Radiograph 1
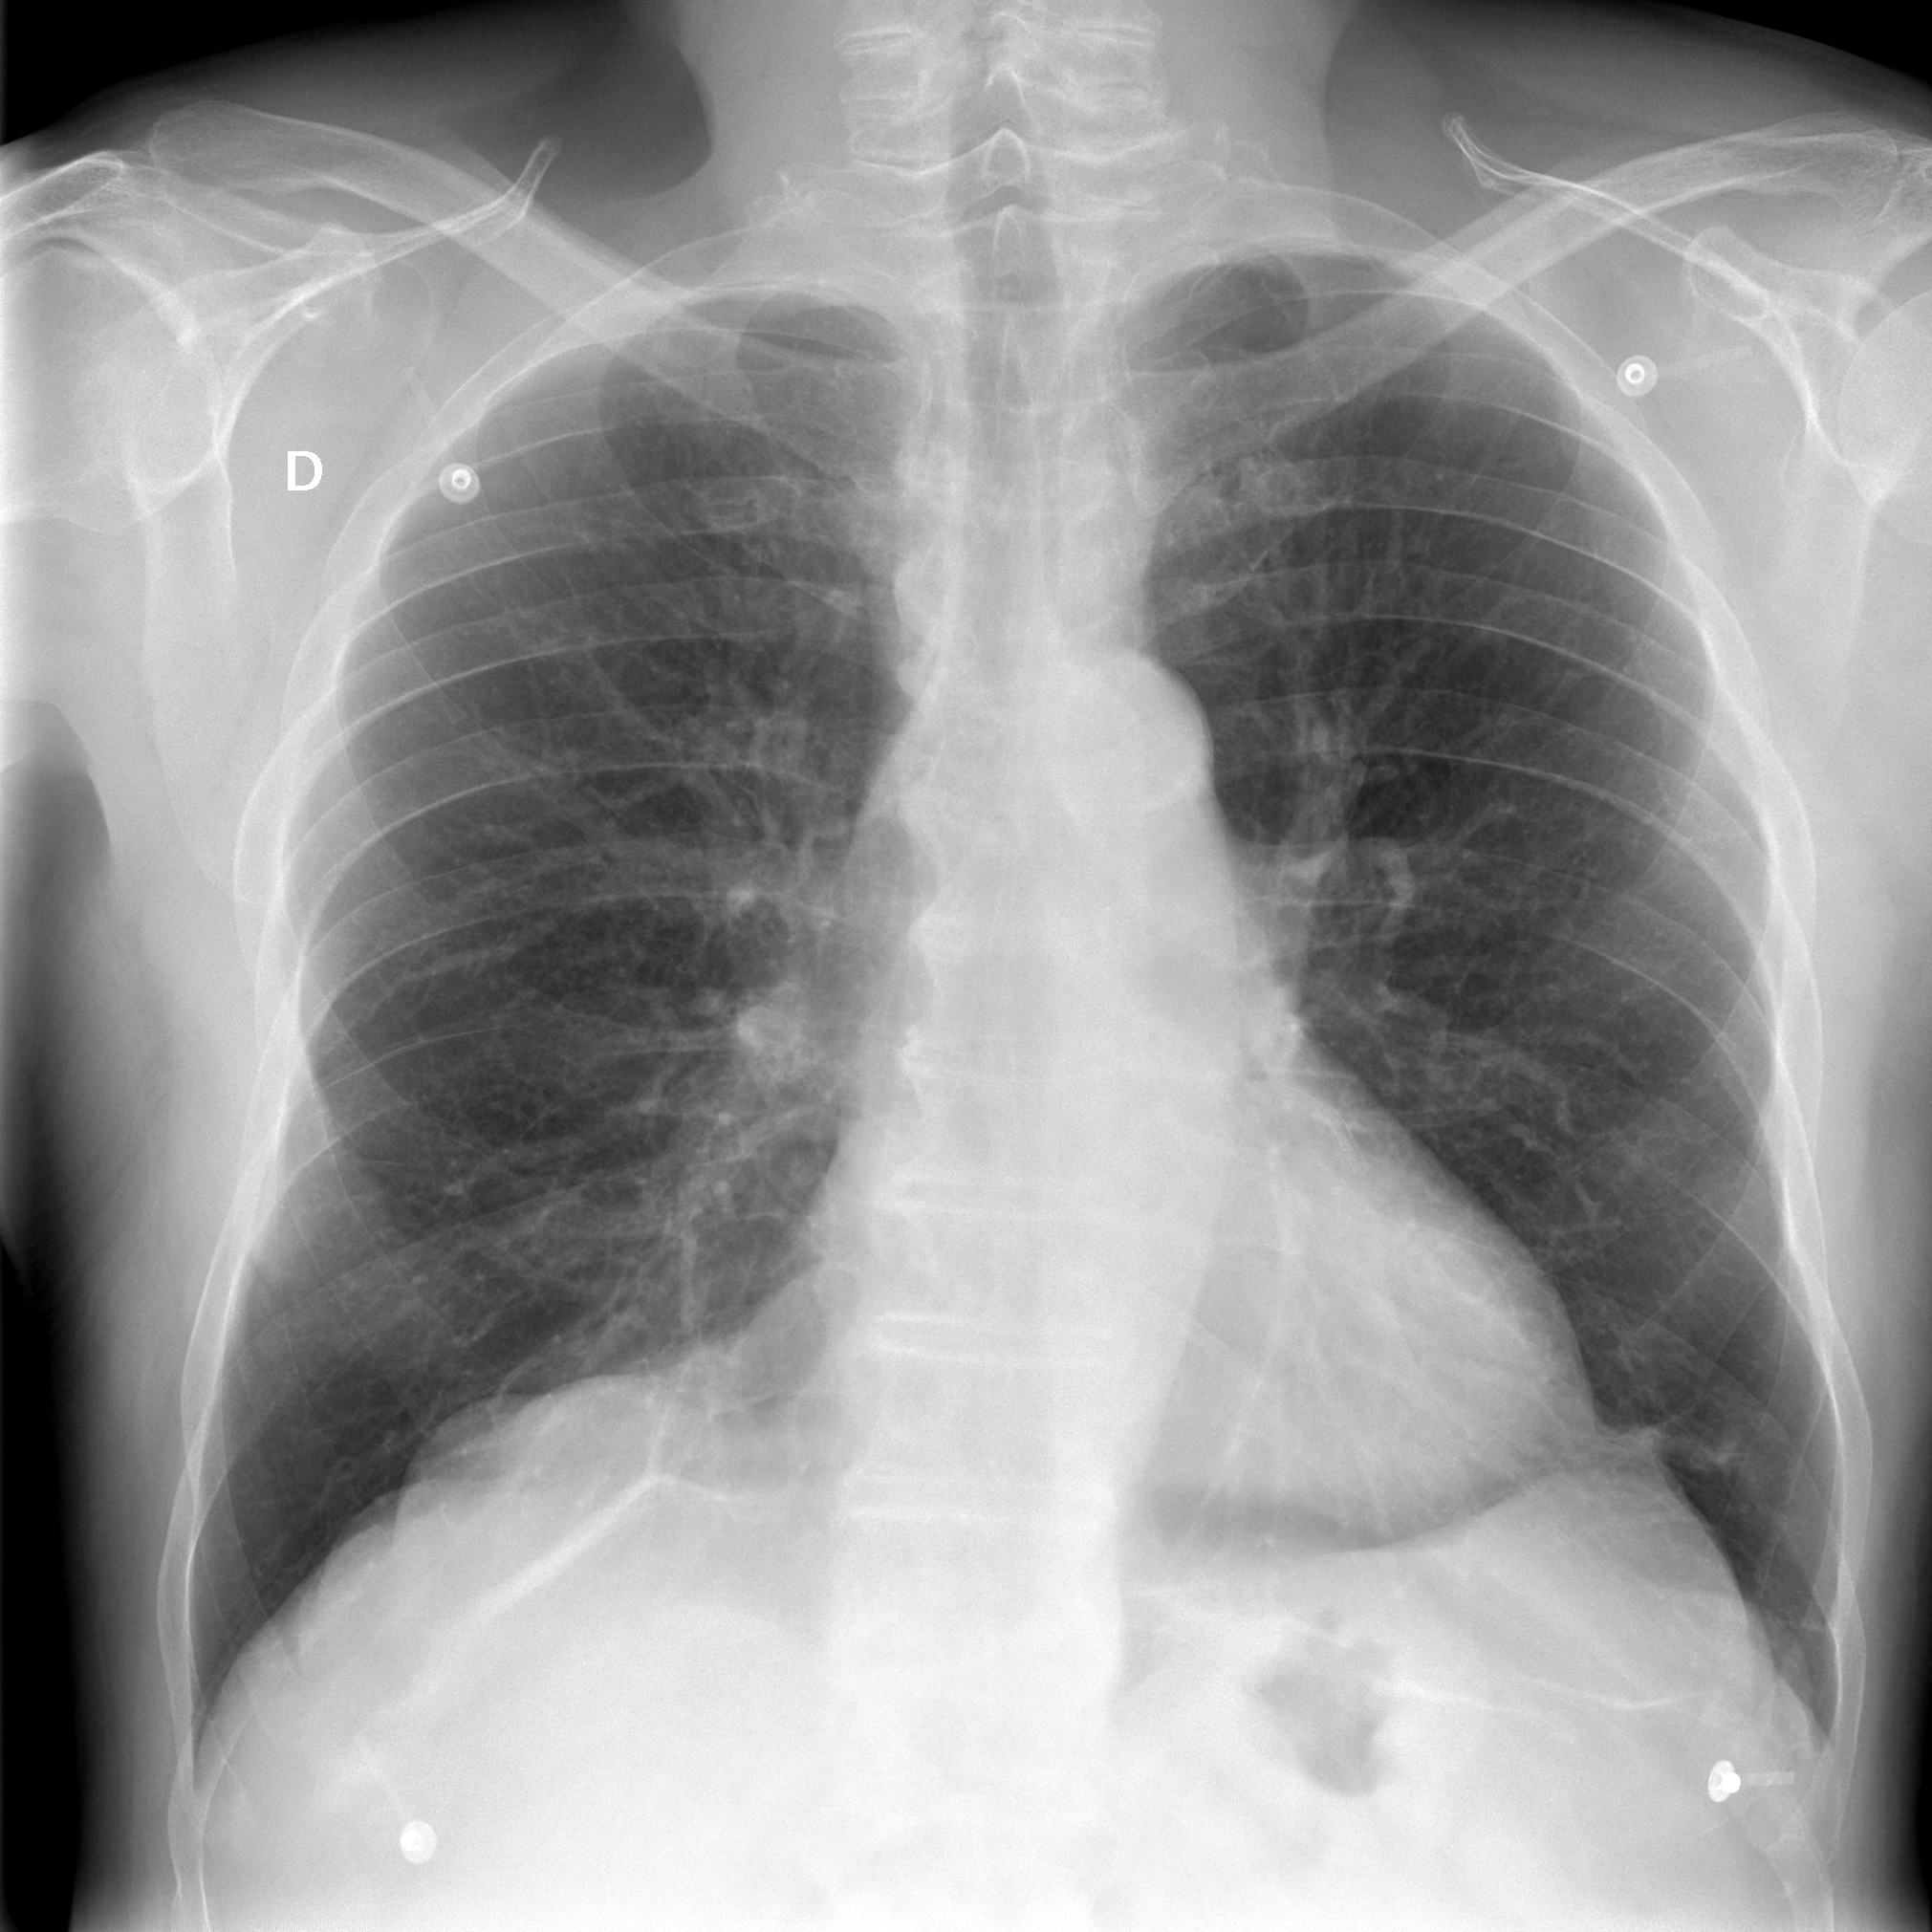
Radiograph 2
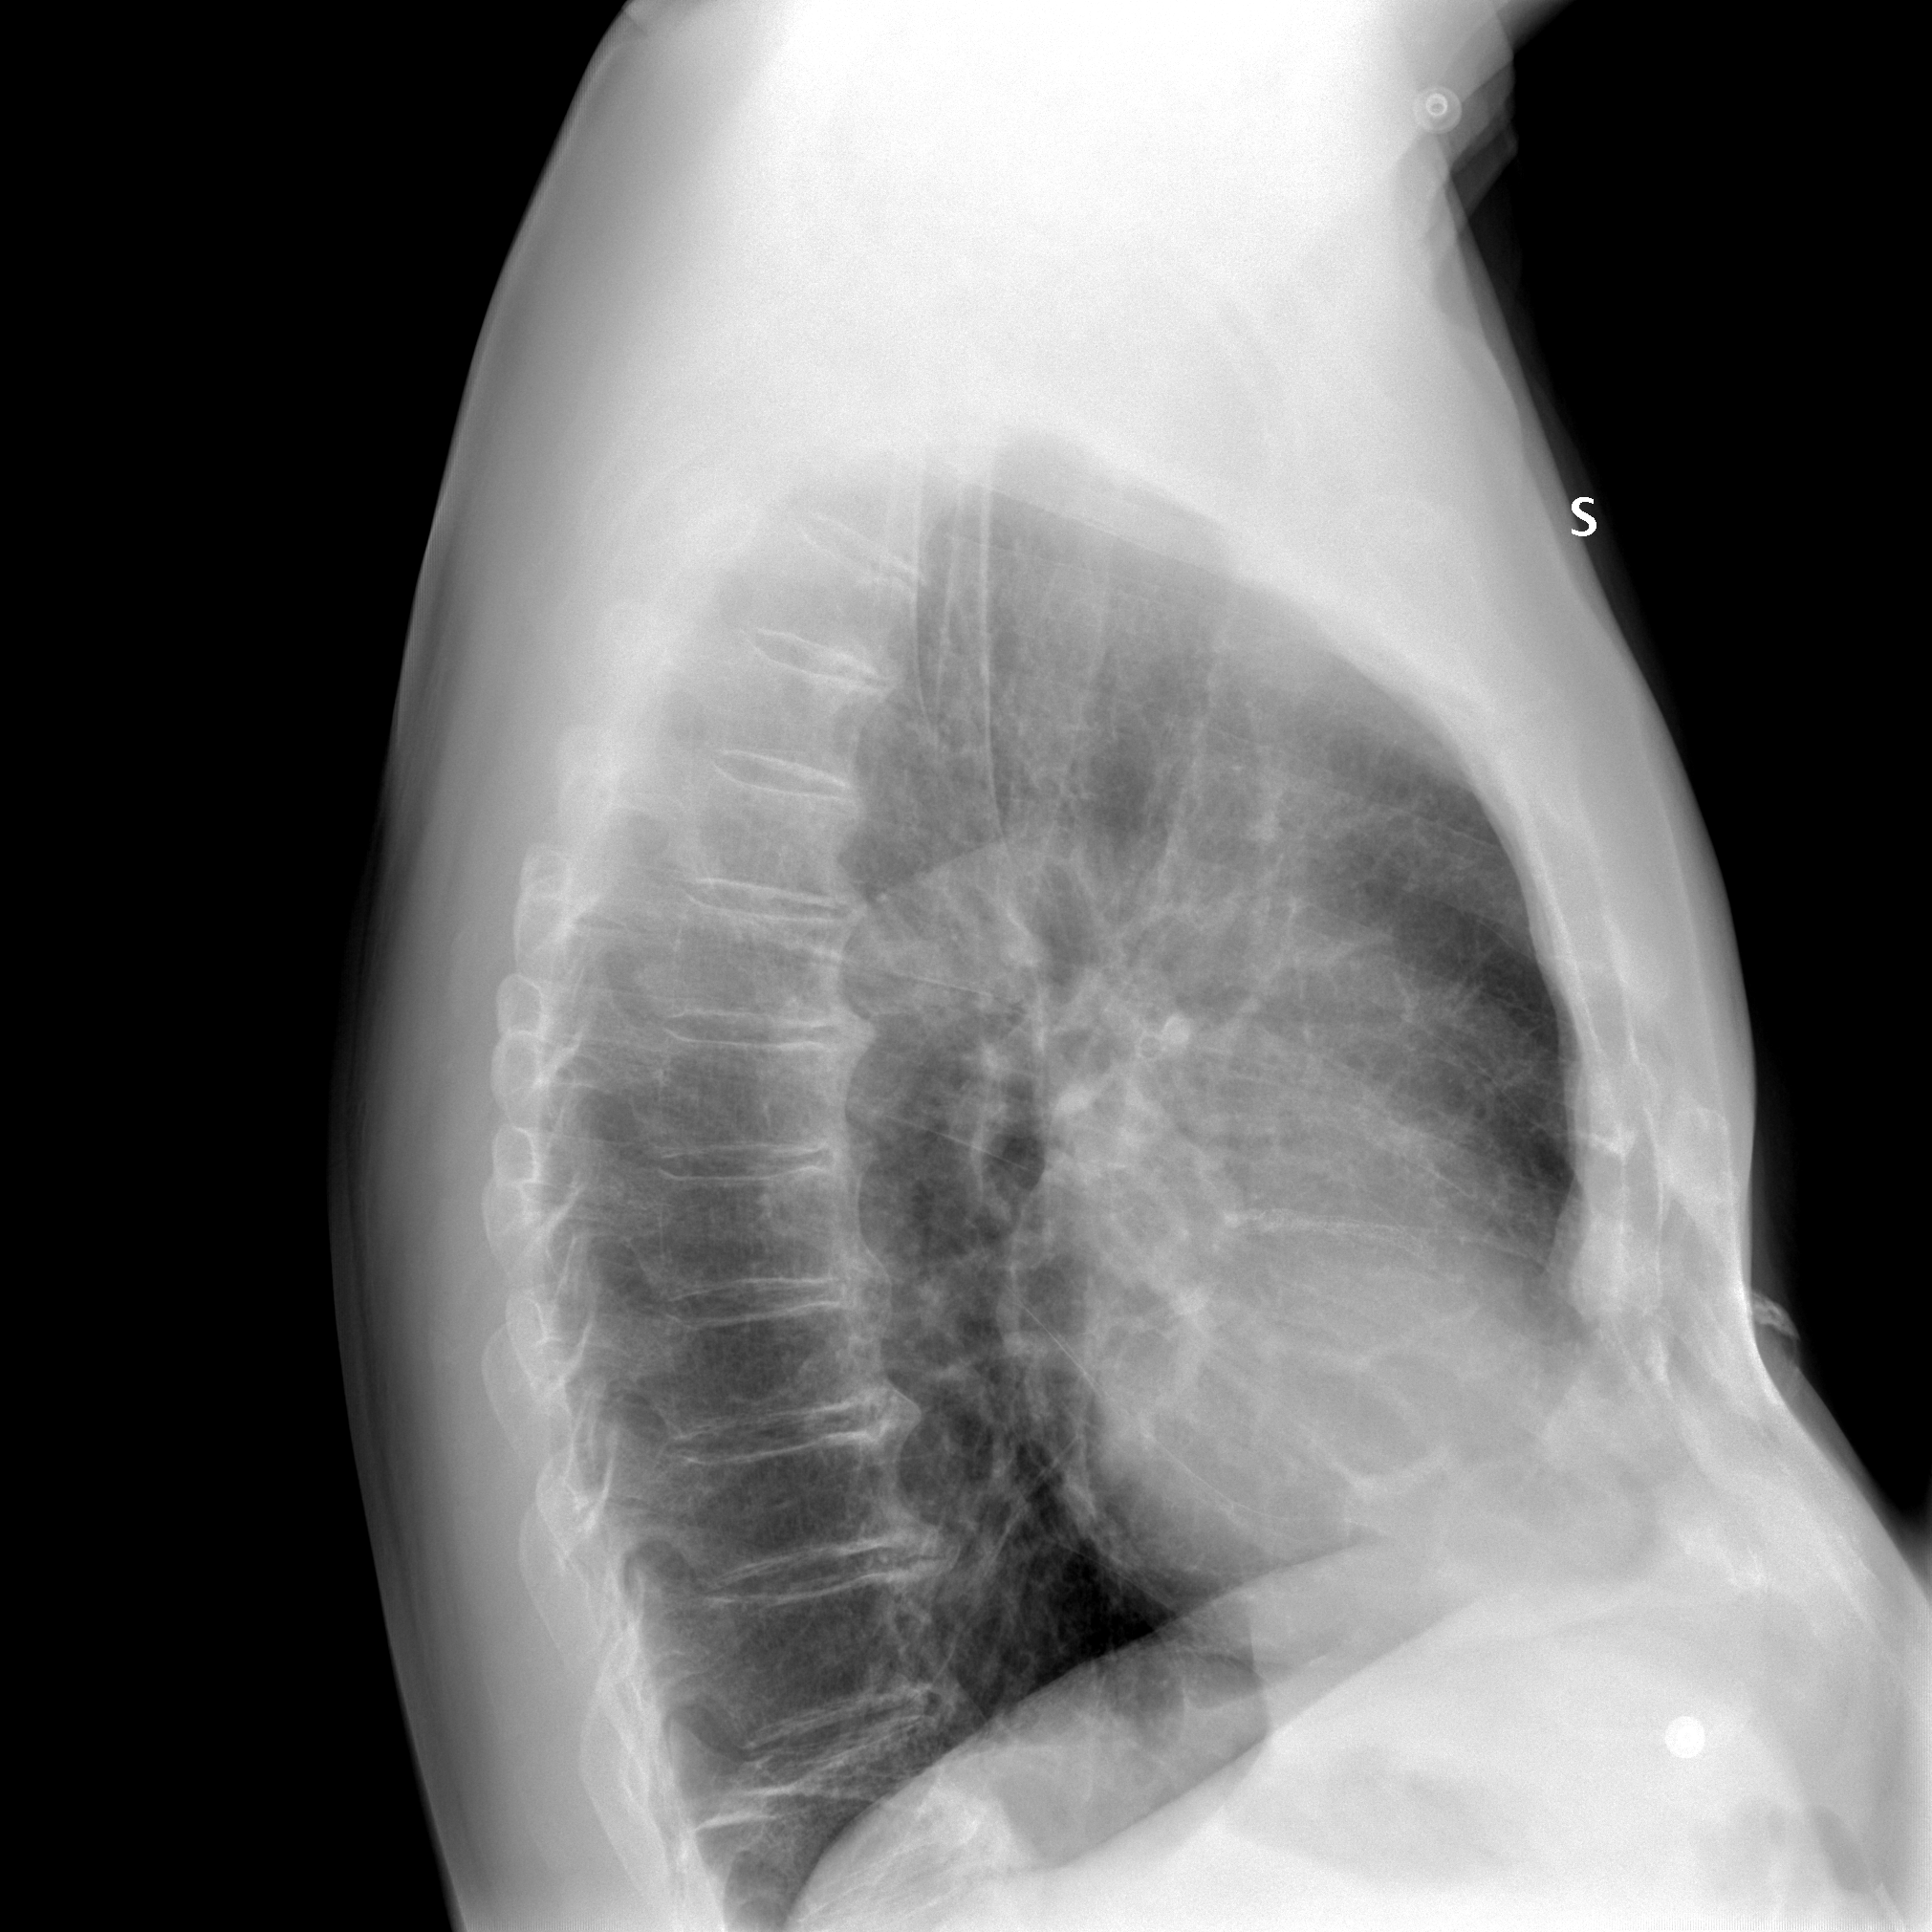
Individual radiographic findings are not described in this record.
Examination: CXR
Projection: PA (Radiograph 1), lateral (Radiograph 2)
COVID-19 swab: negative (virus not detected)
Recorded assessment: no apparent lung finding recorded